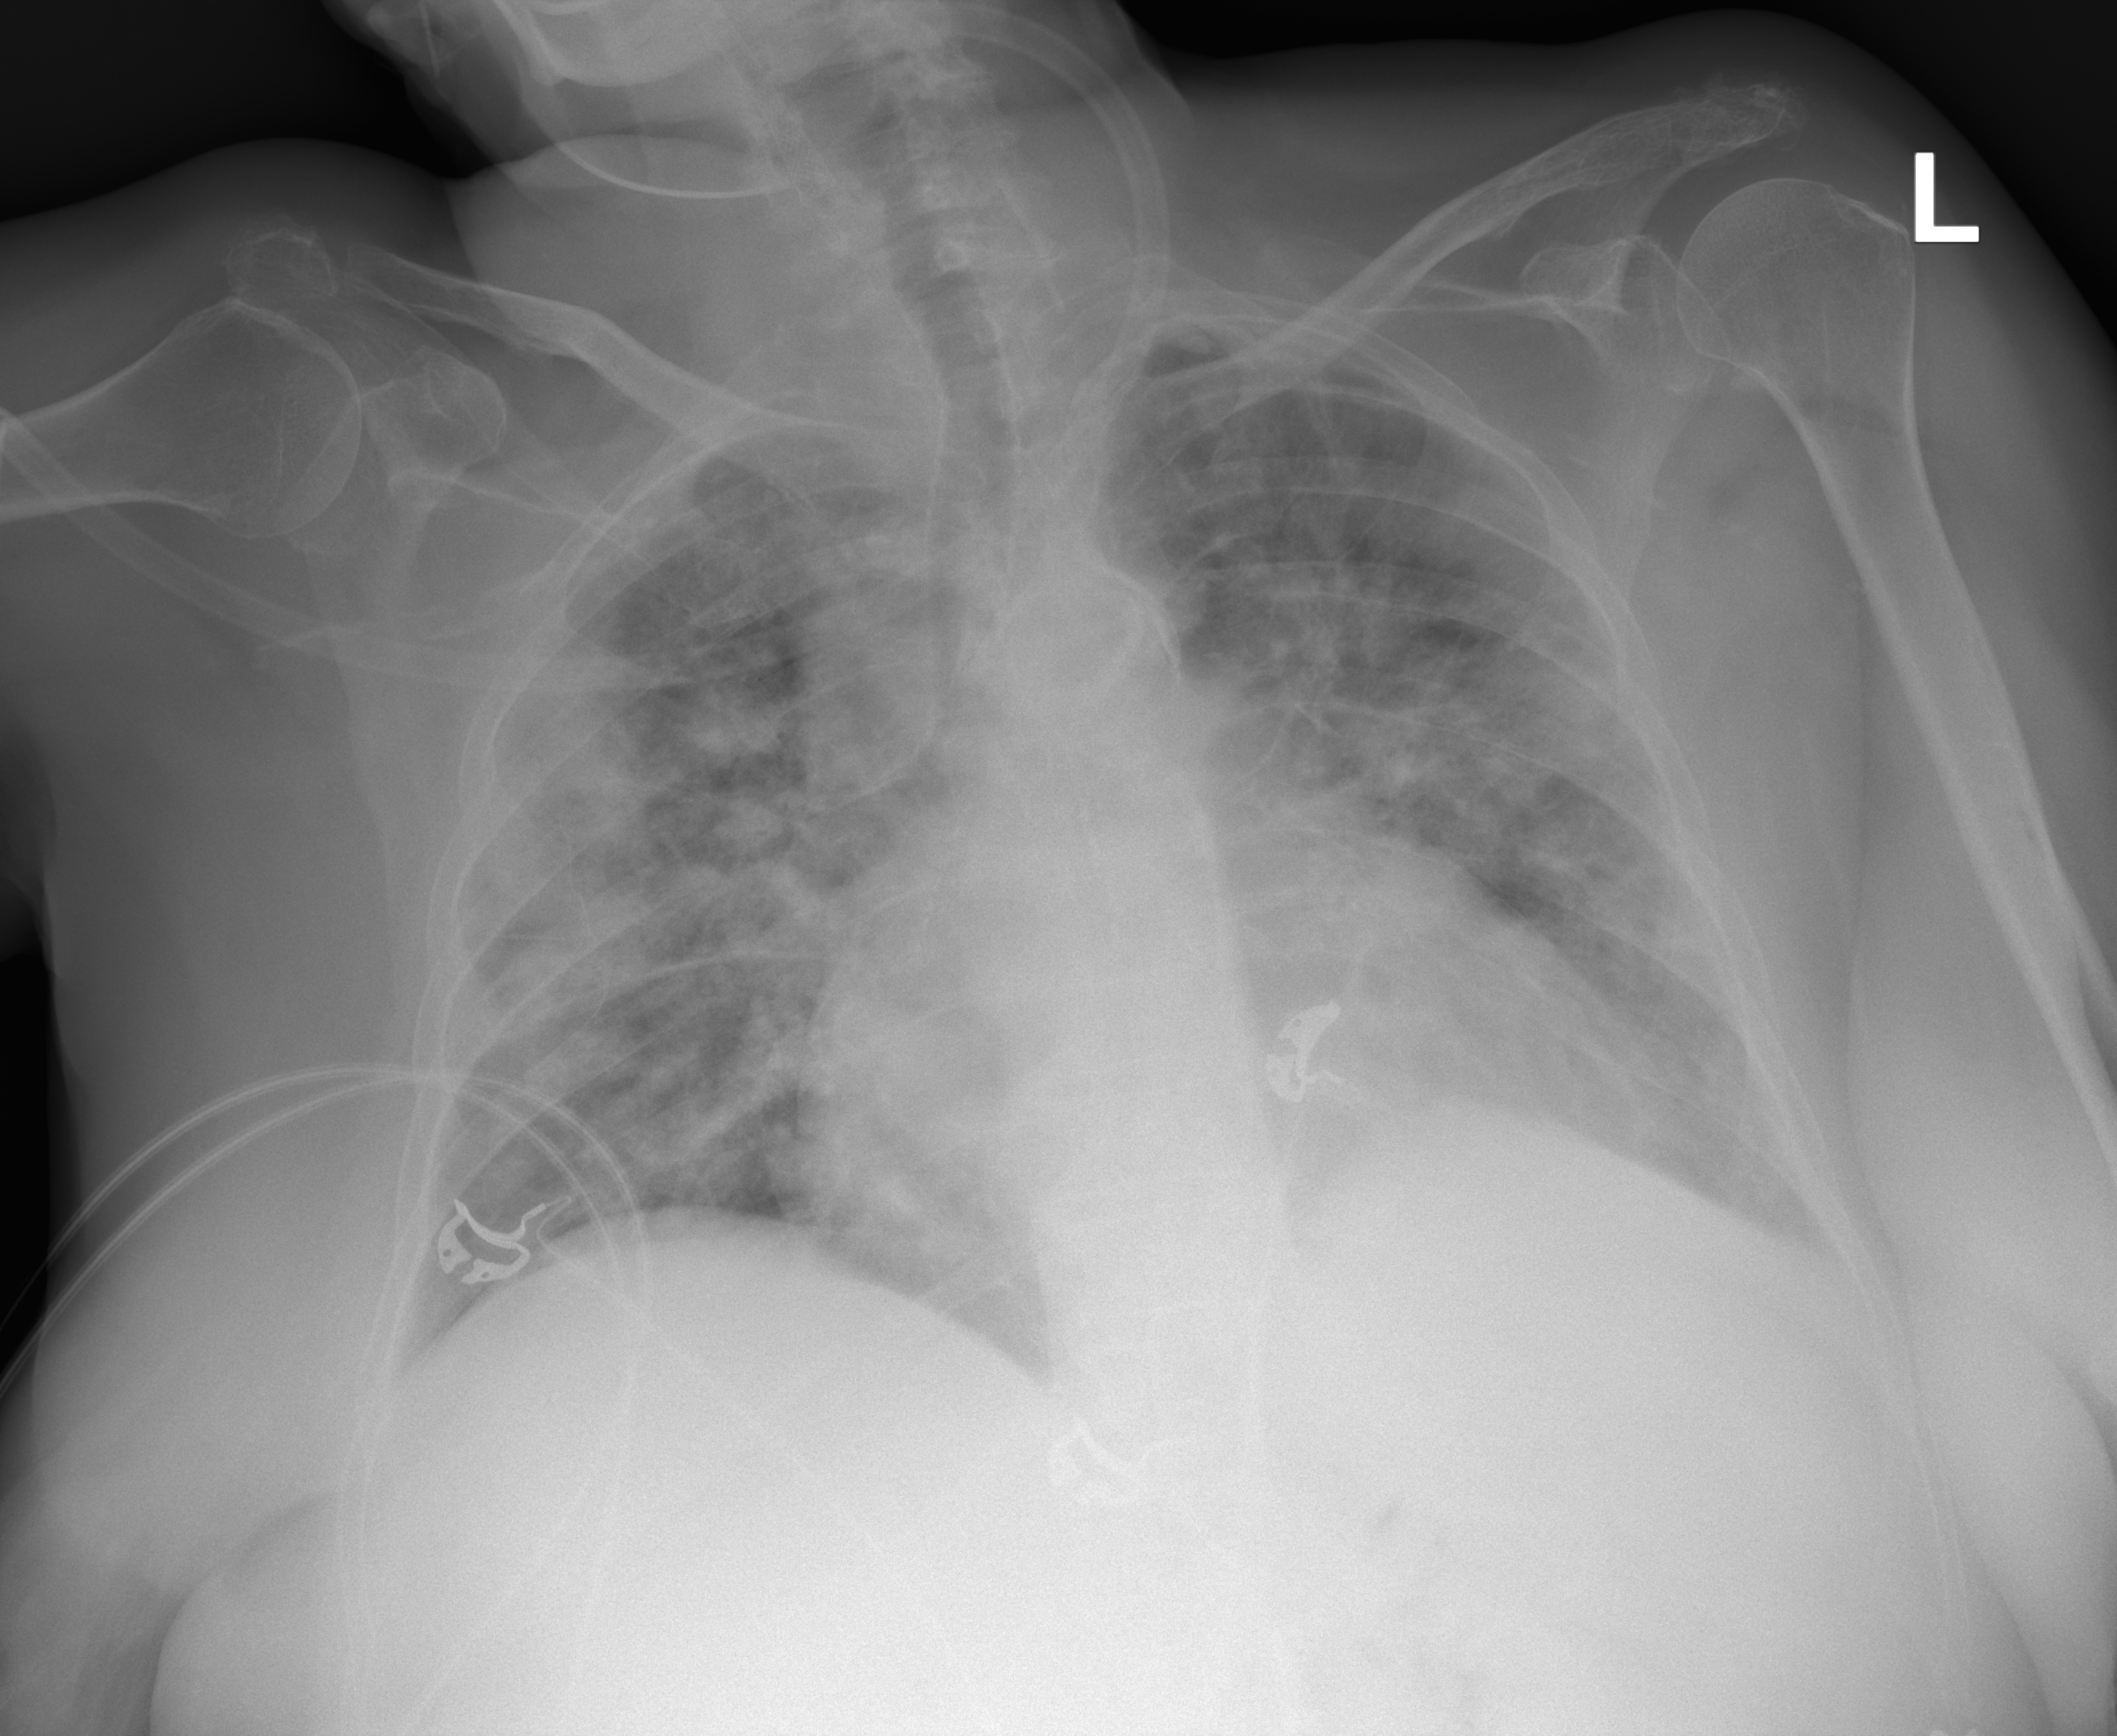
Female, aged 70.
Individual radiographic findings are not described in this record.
Chest radiograph, anteroposterior (AP) view.
LABORATORY (SARS-CoV-2, nasopharyngeal swab):
Positive (virus detected).
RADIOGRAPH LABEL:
Radiological finding recorded.